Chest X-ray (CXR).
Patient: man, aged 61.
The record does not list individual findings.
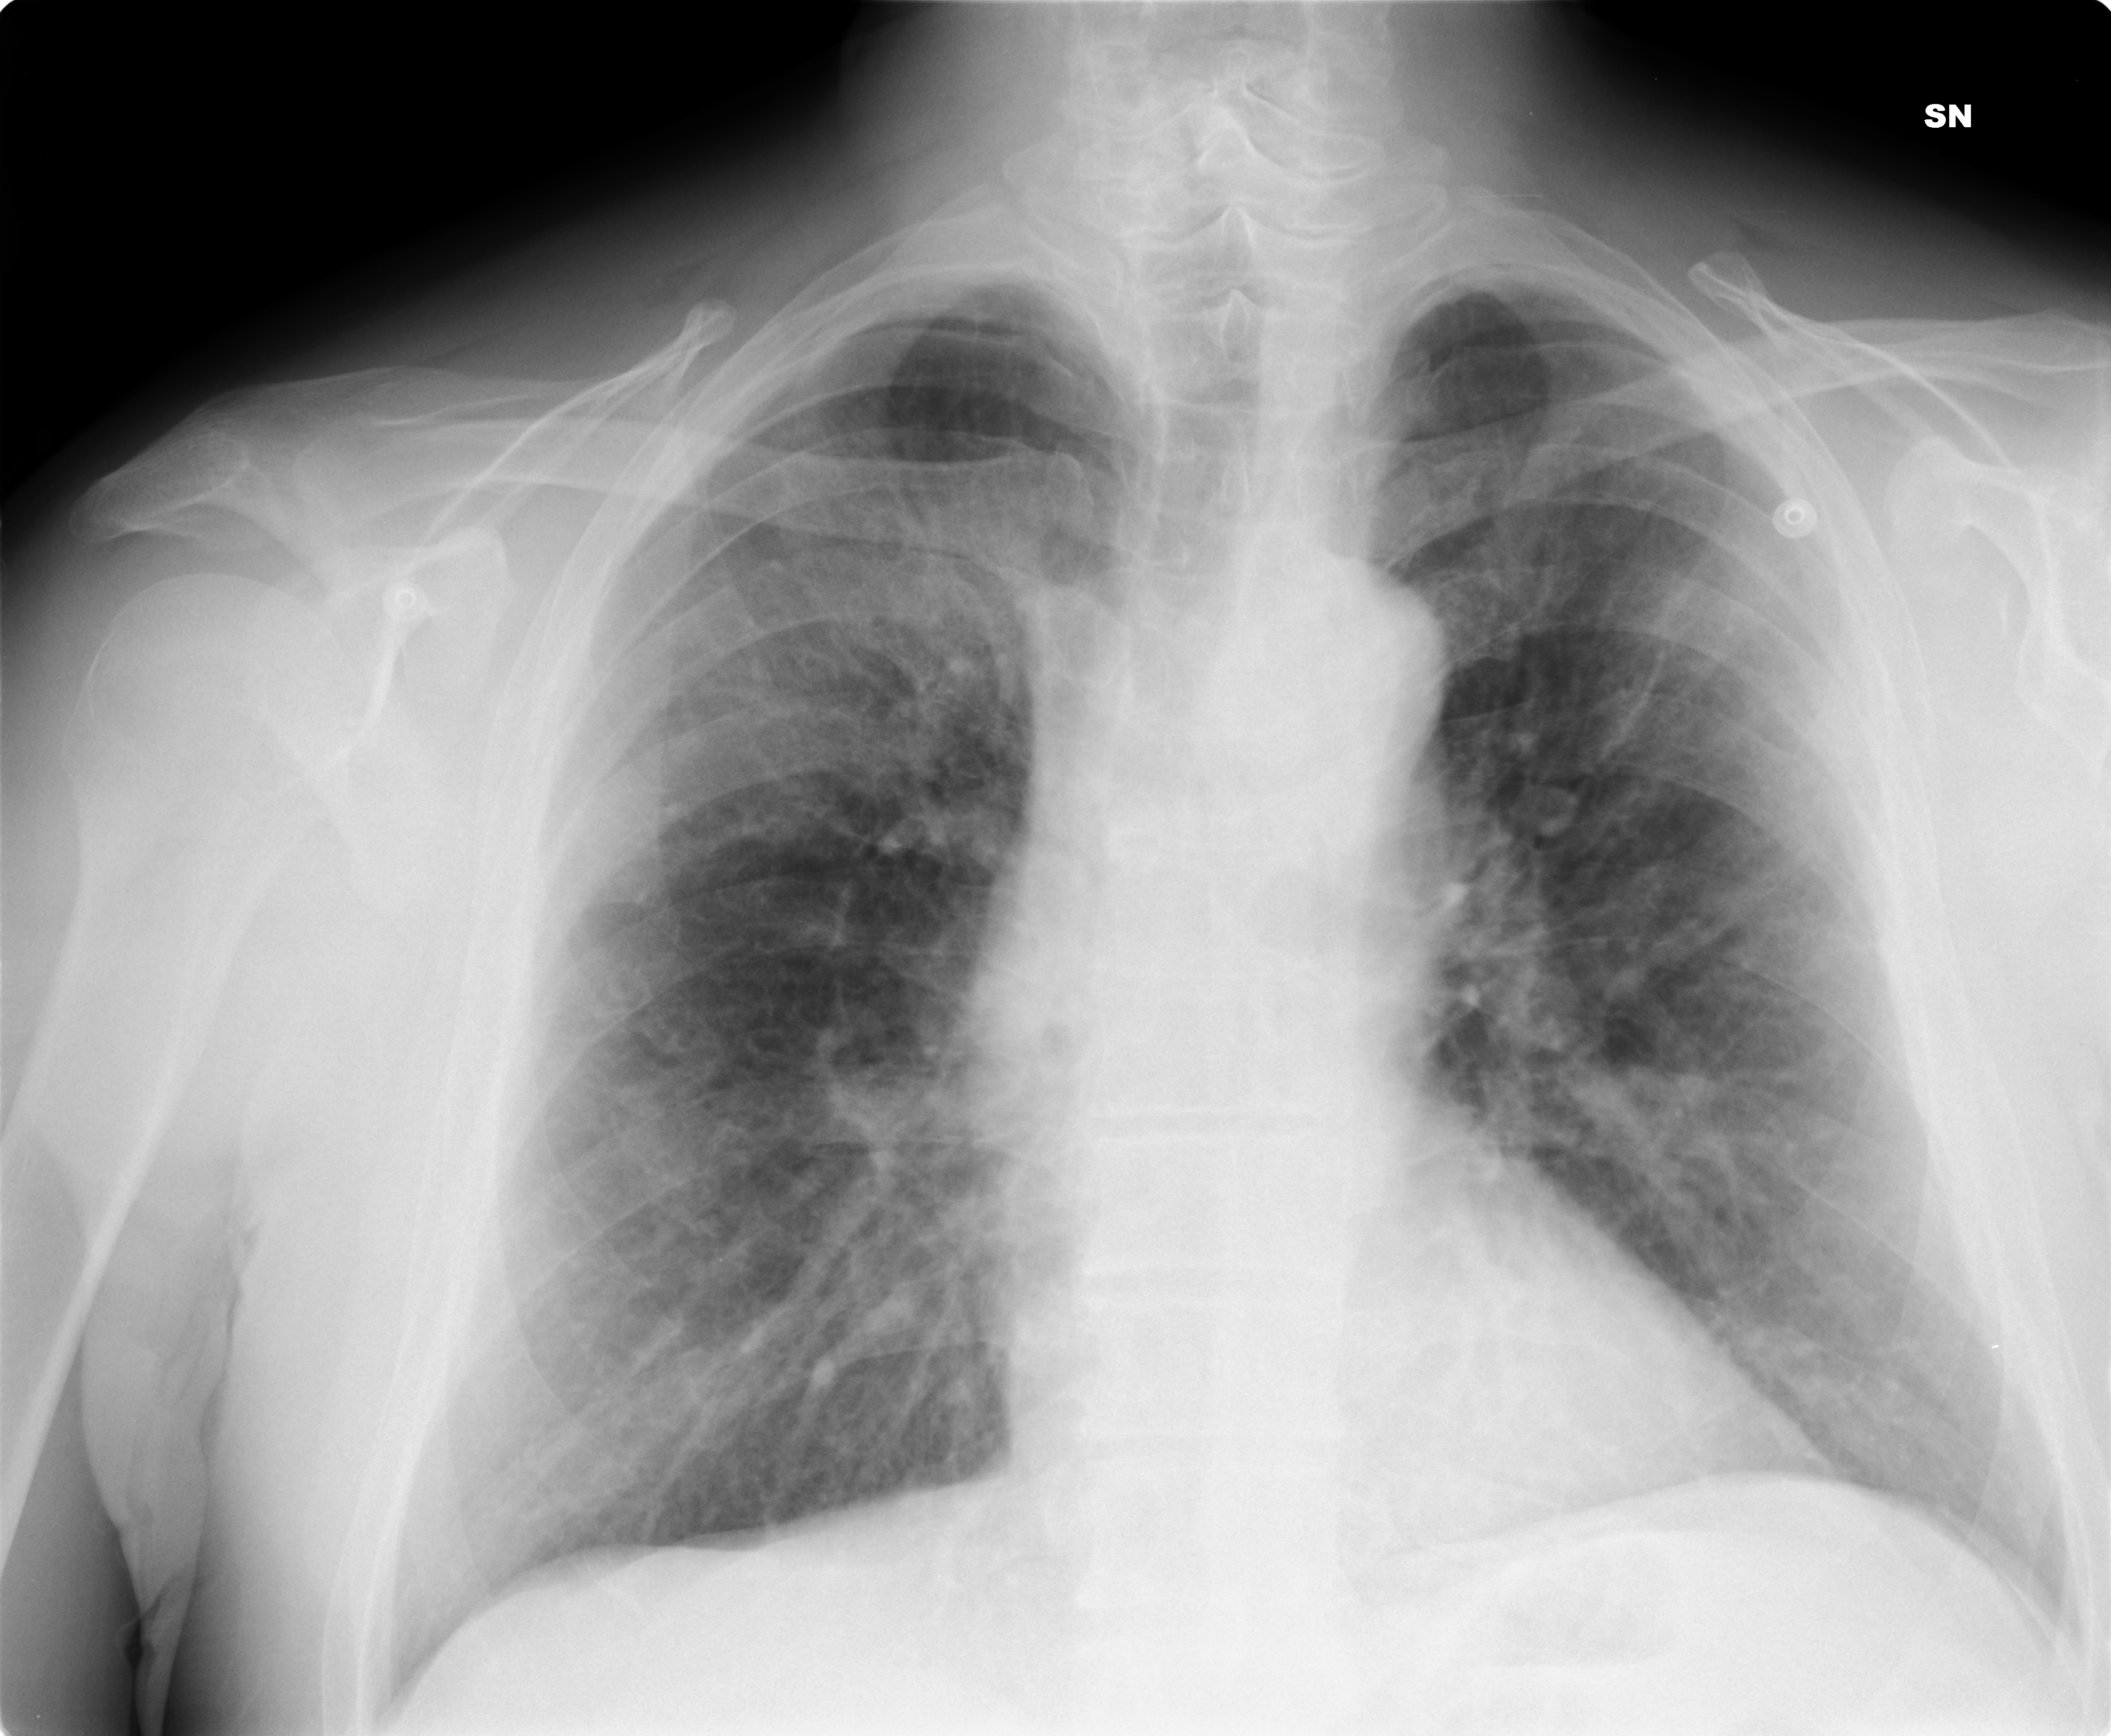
SARS-CoV-2 swab:
Positive (virus detected).
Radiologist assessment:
Abnormal (finding recorded).